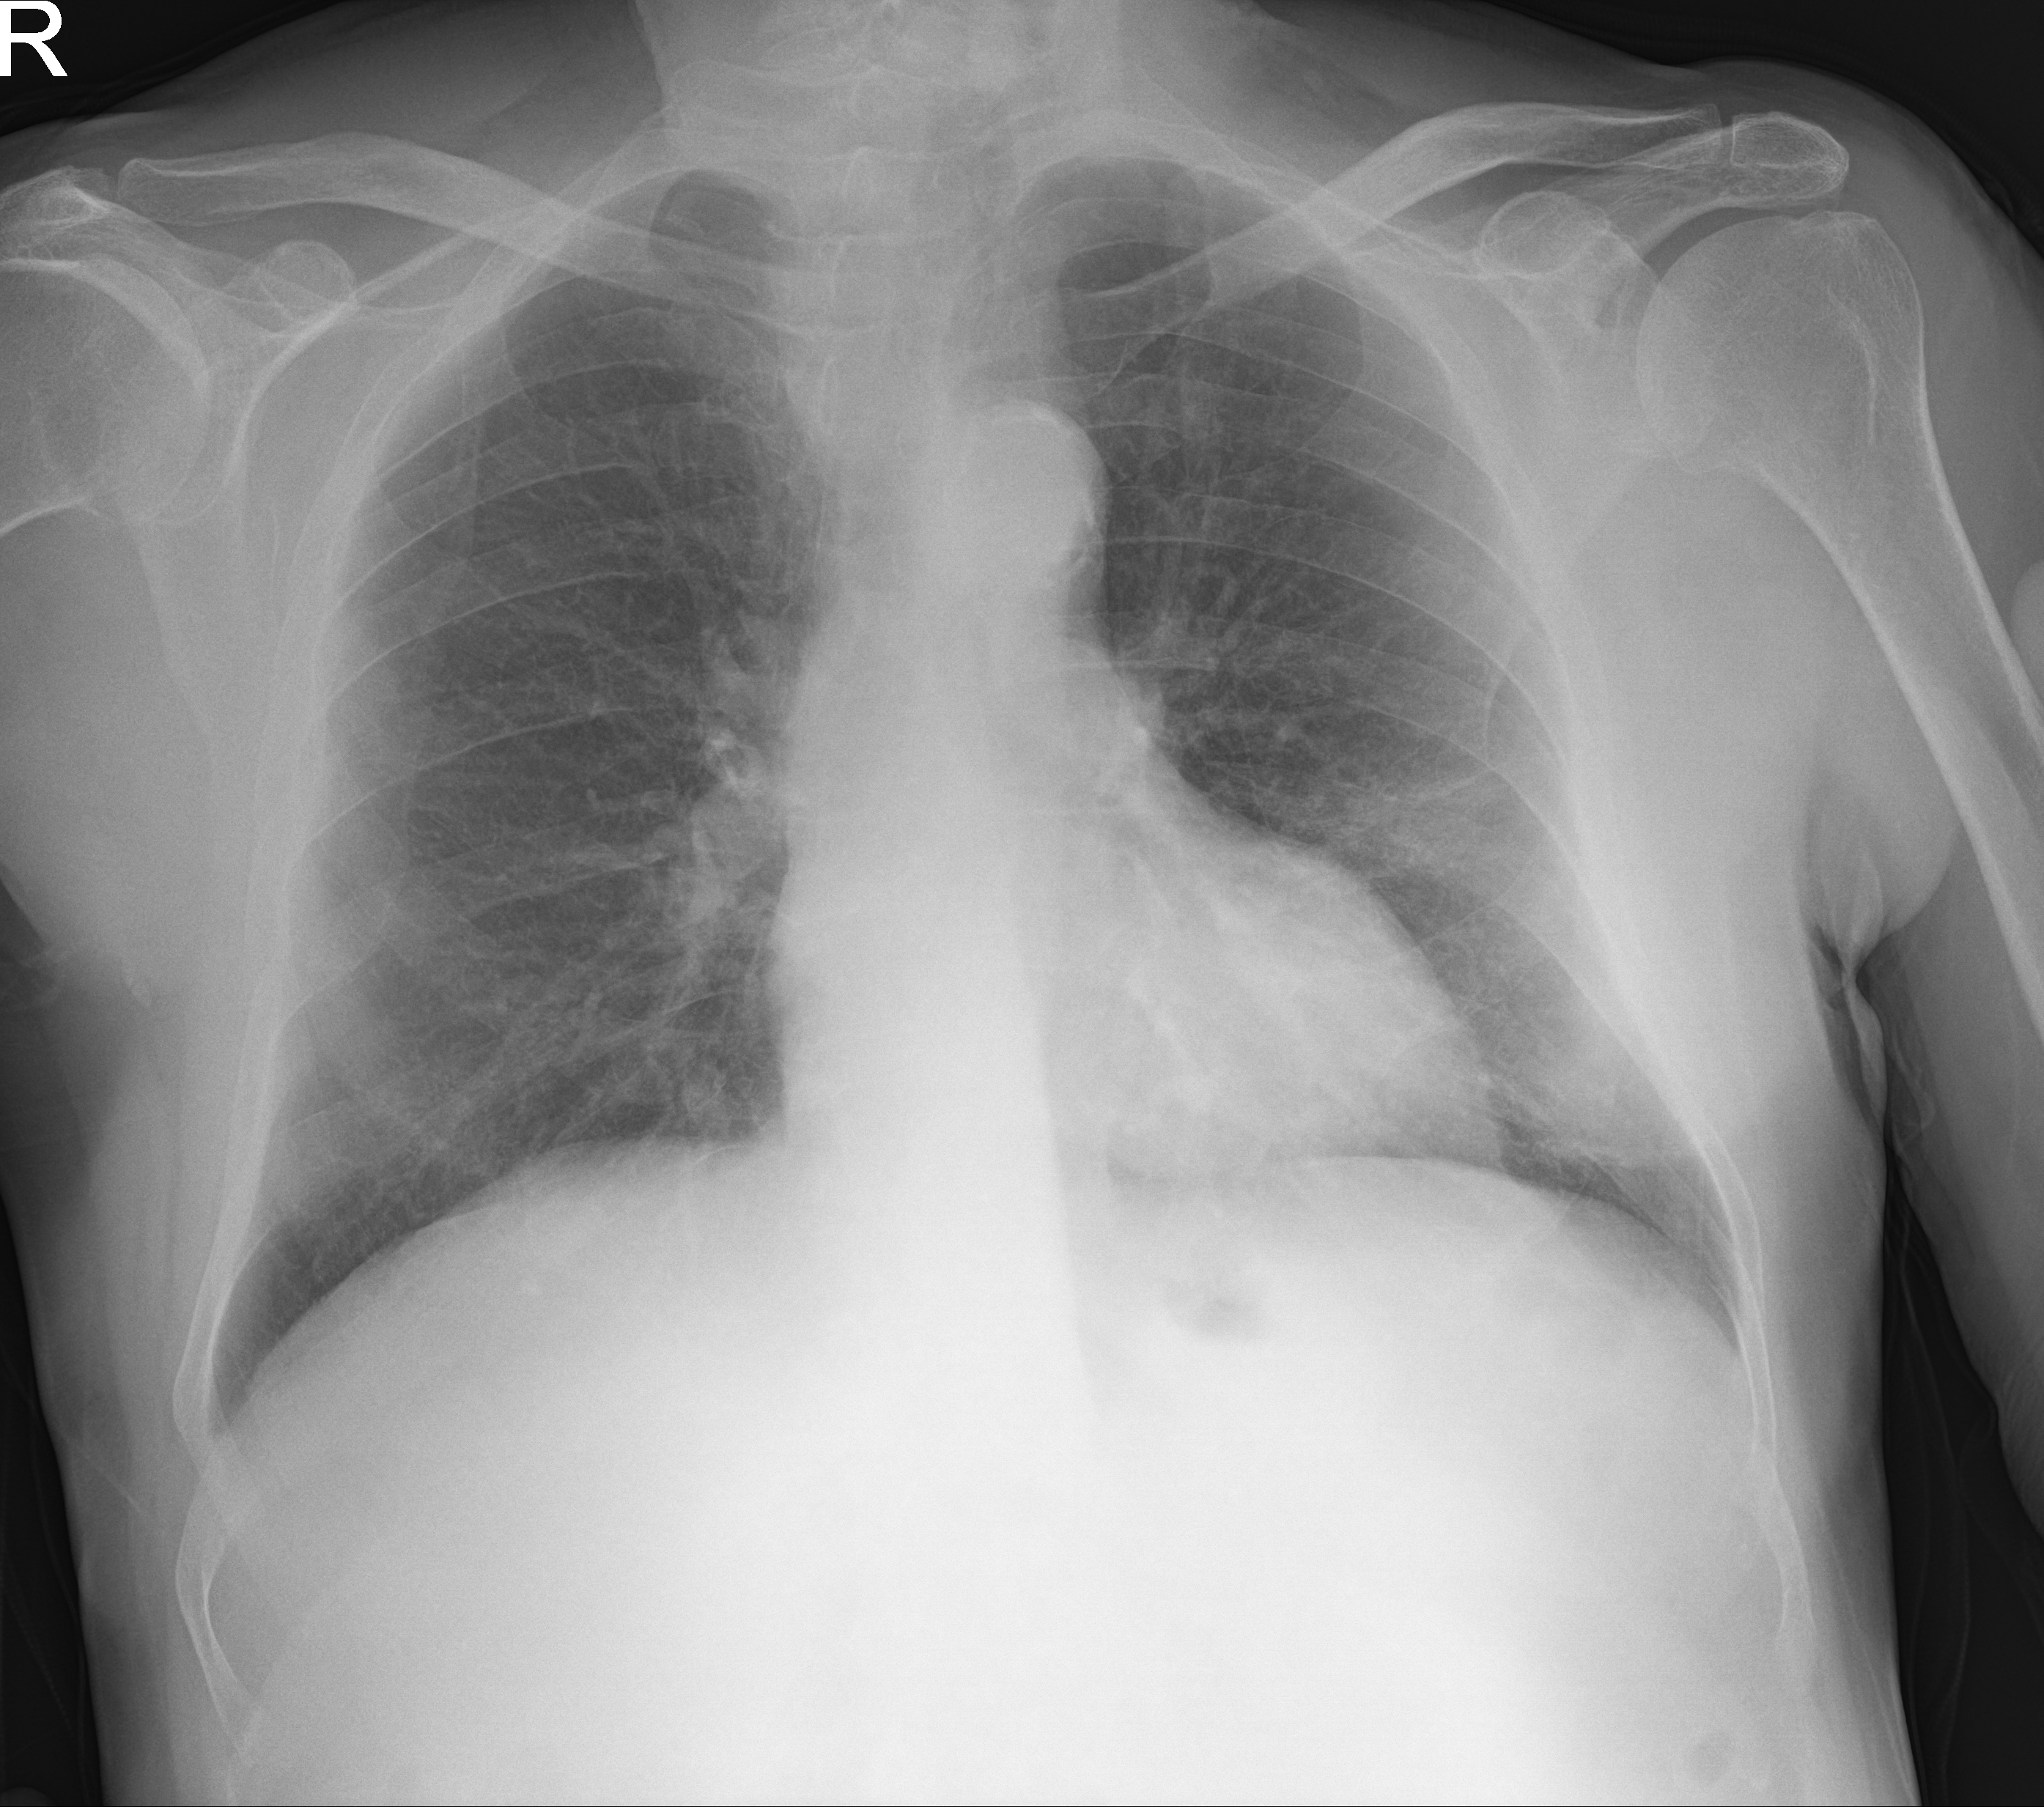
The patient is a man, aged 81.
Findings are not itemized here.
Radiograph of the thorax, anteroposterior (AP) projection.
The patient tested positive for COVID-19 on a nasopharyngeal swab.